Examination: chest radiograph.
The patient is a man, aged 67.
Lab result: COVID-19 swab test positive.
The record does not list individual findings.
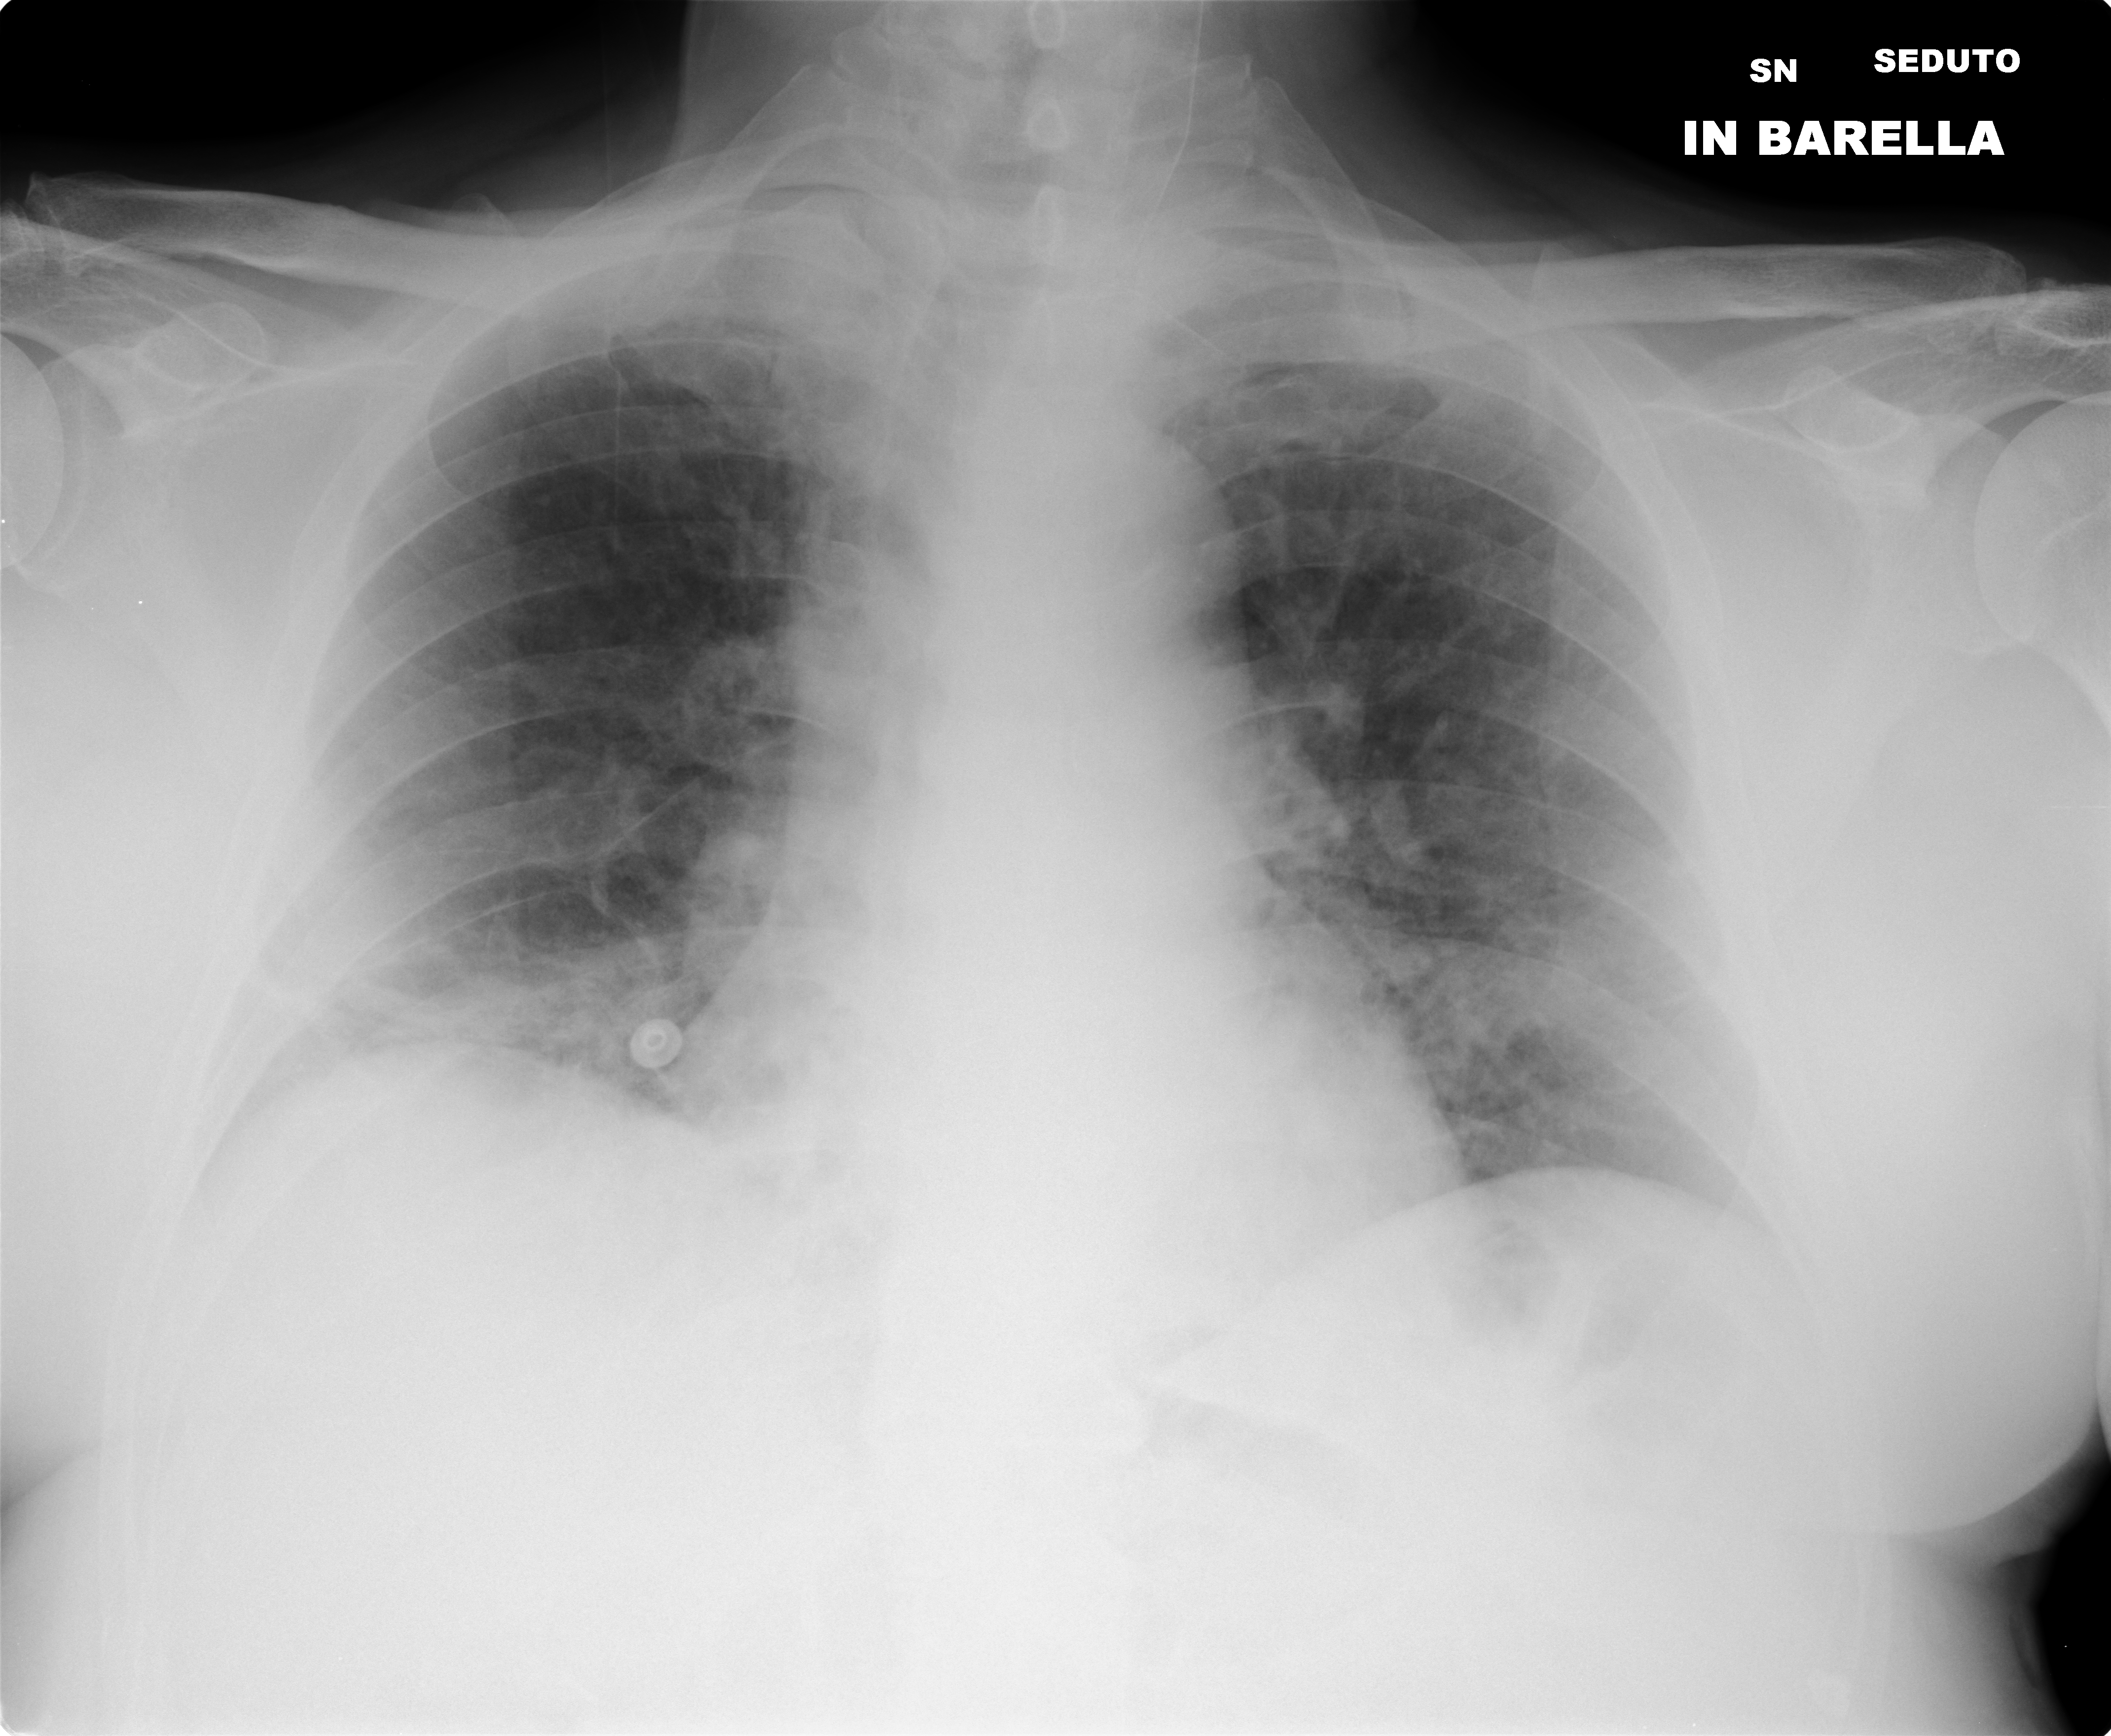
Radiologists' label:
Radiological finding recorded.